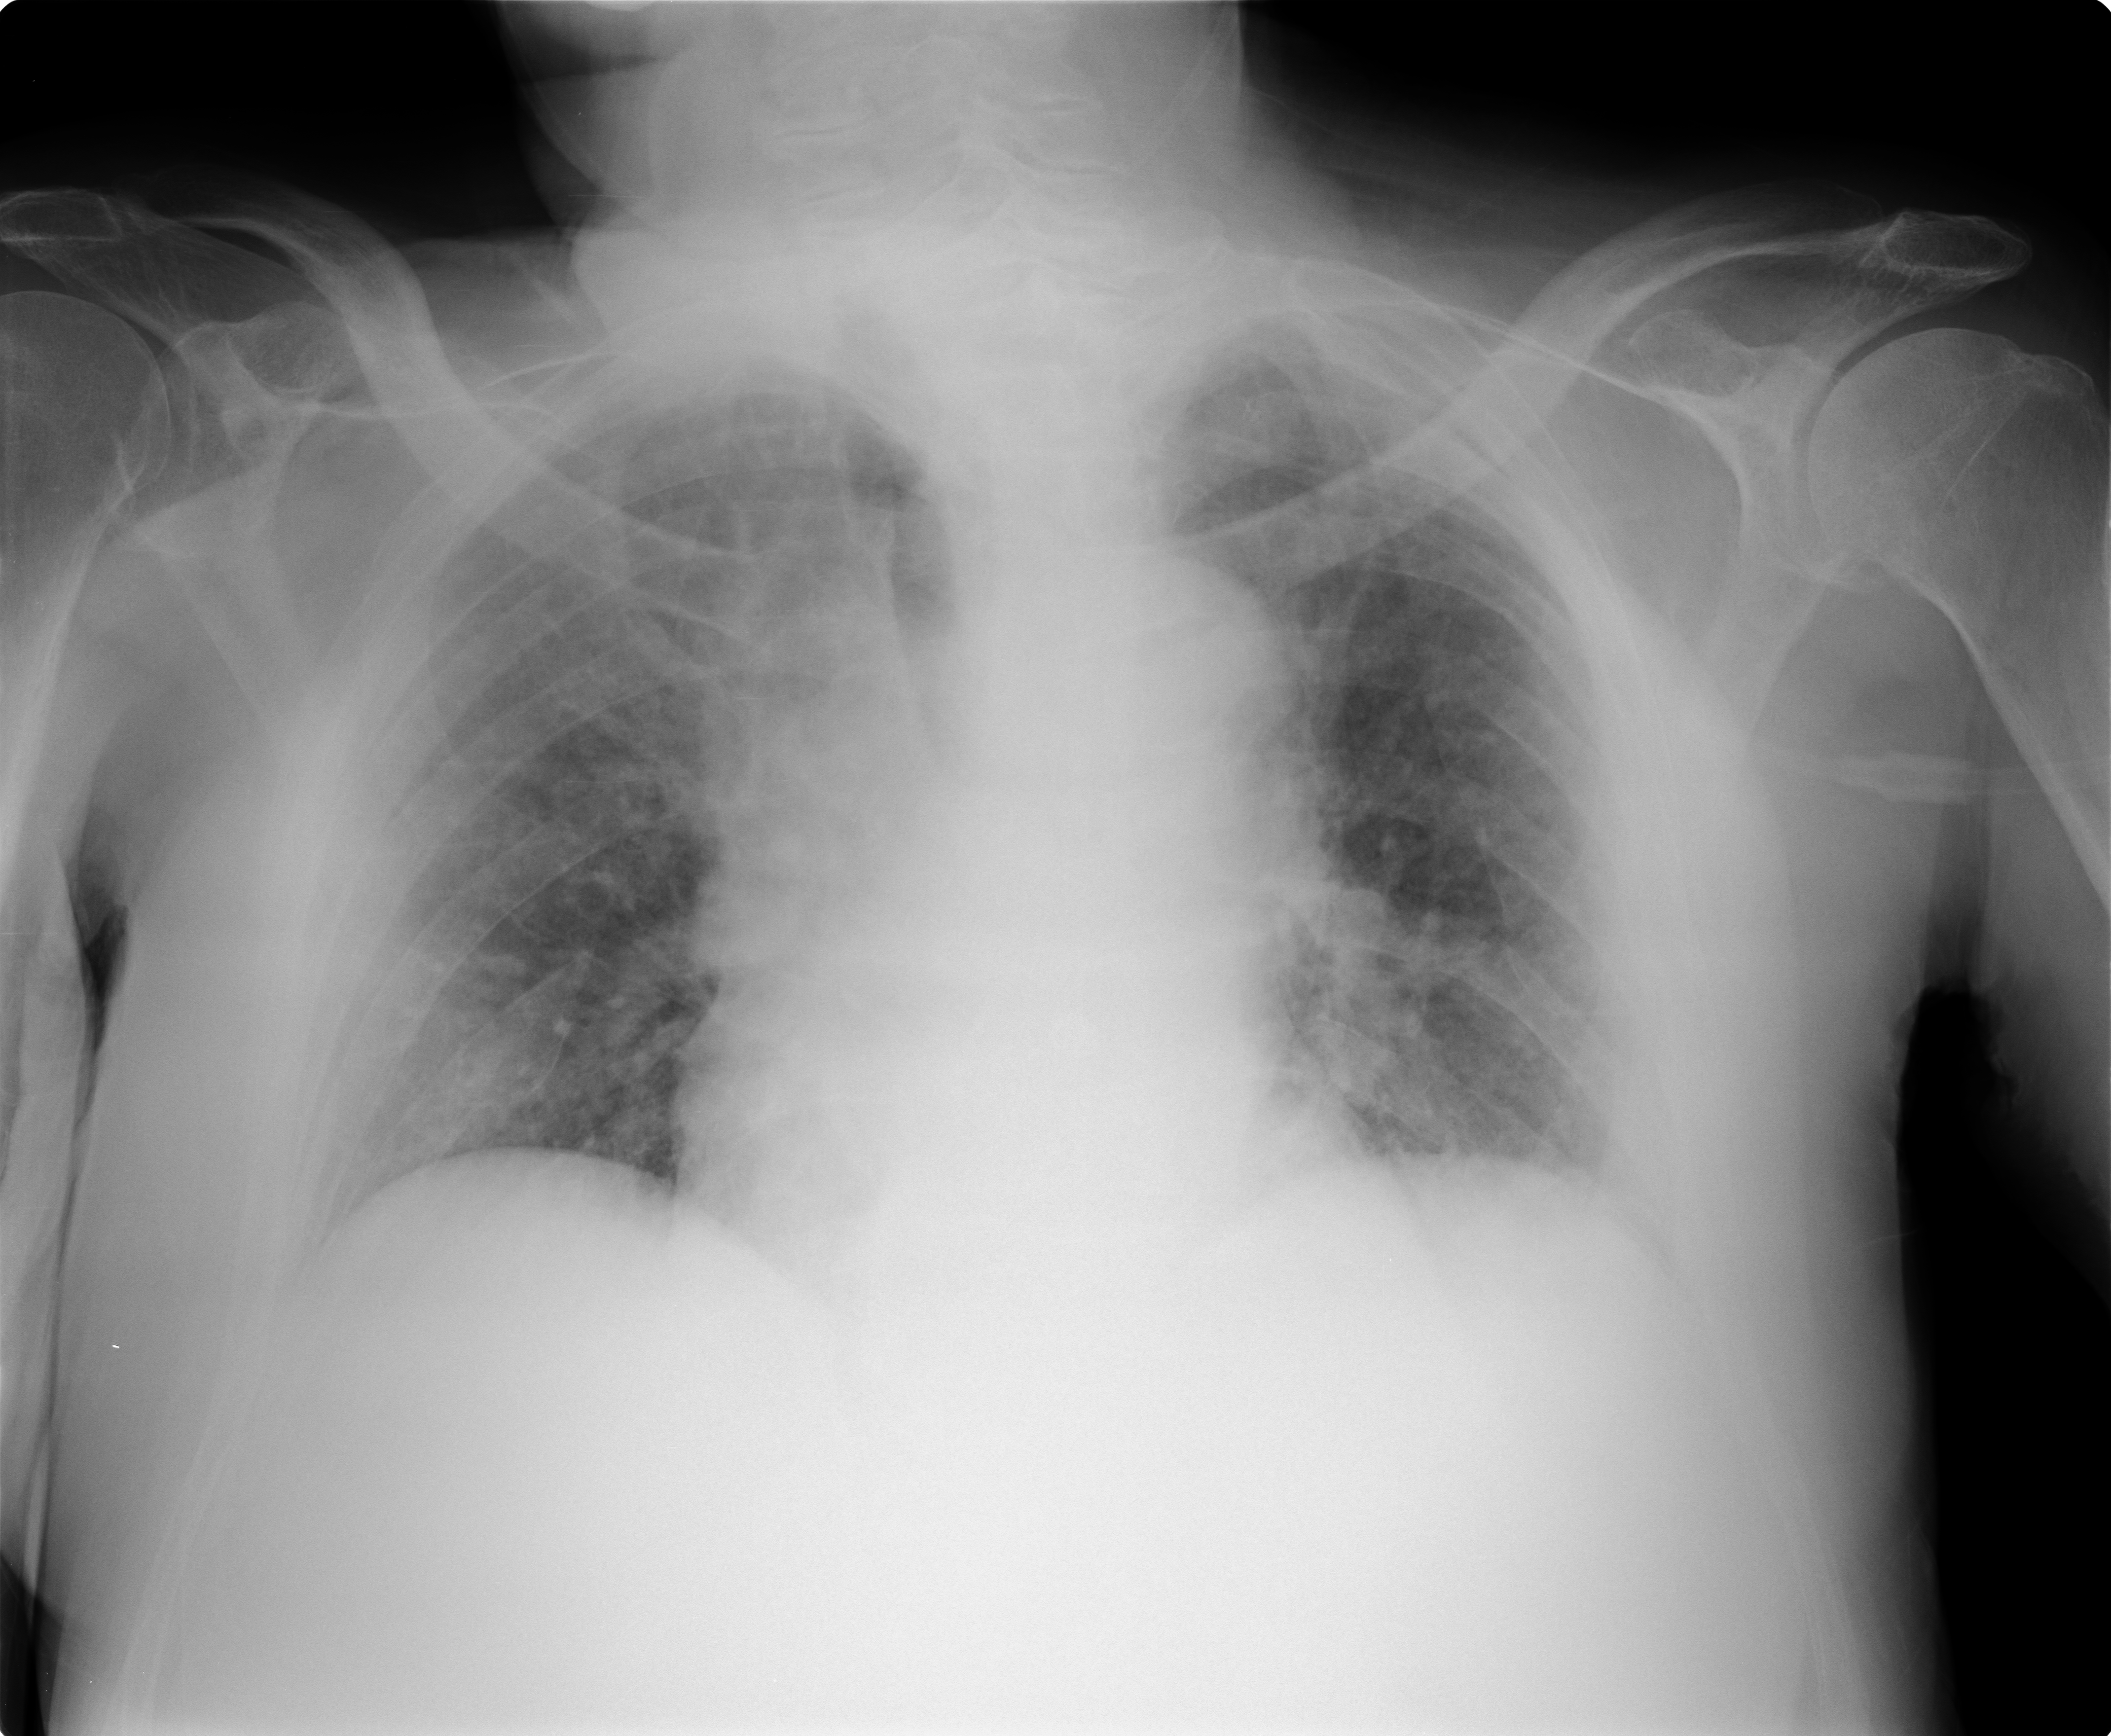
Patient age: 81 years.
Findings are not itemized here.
{
  "exam": "CXR",
  "sex": "male",
  "covid19_swab": "negative (virus not detected)",
  "radiologist_review": "abnormal (finding recorded)"
}